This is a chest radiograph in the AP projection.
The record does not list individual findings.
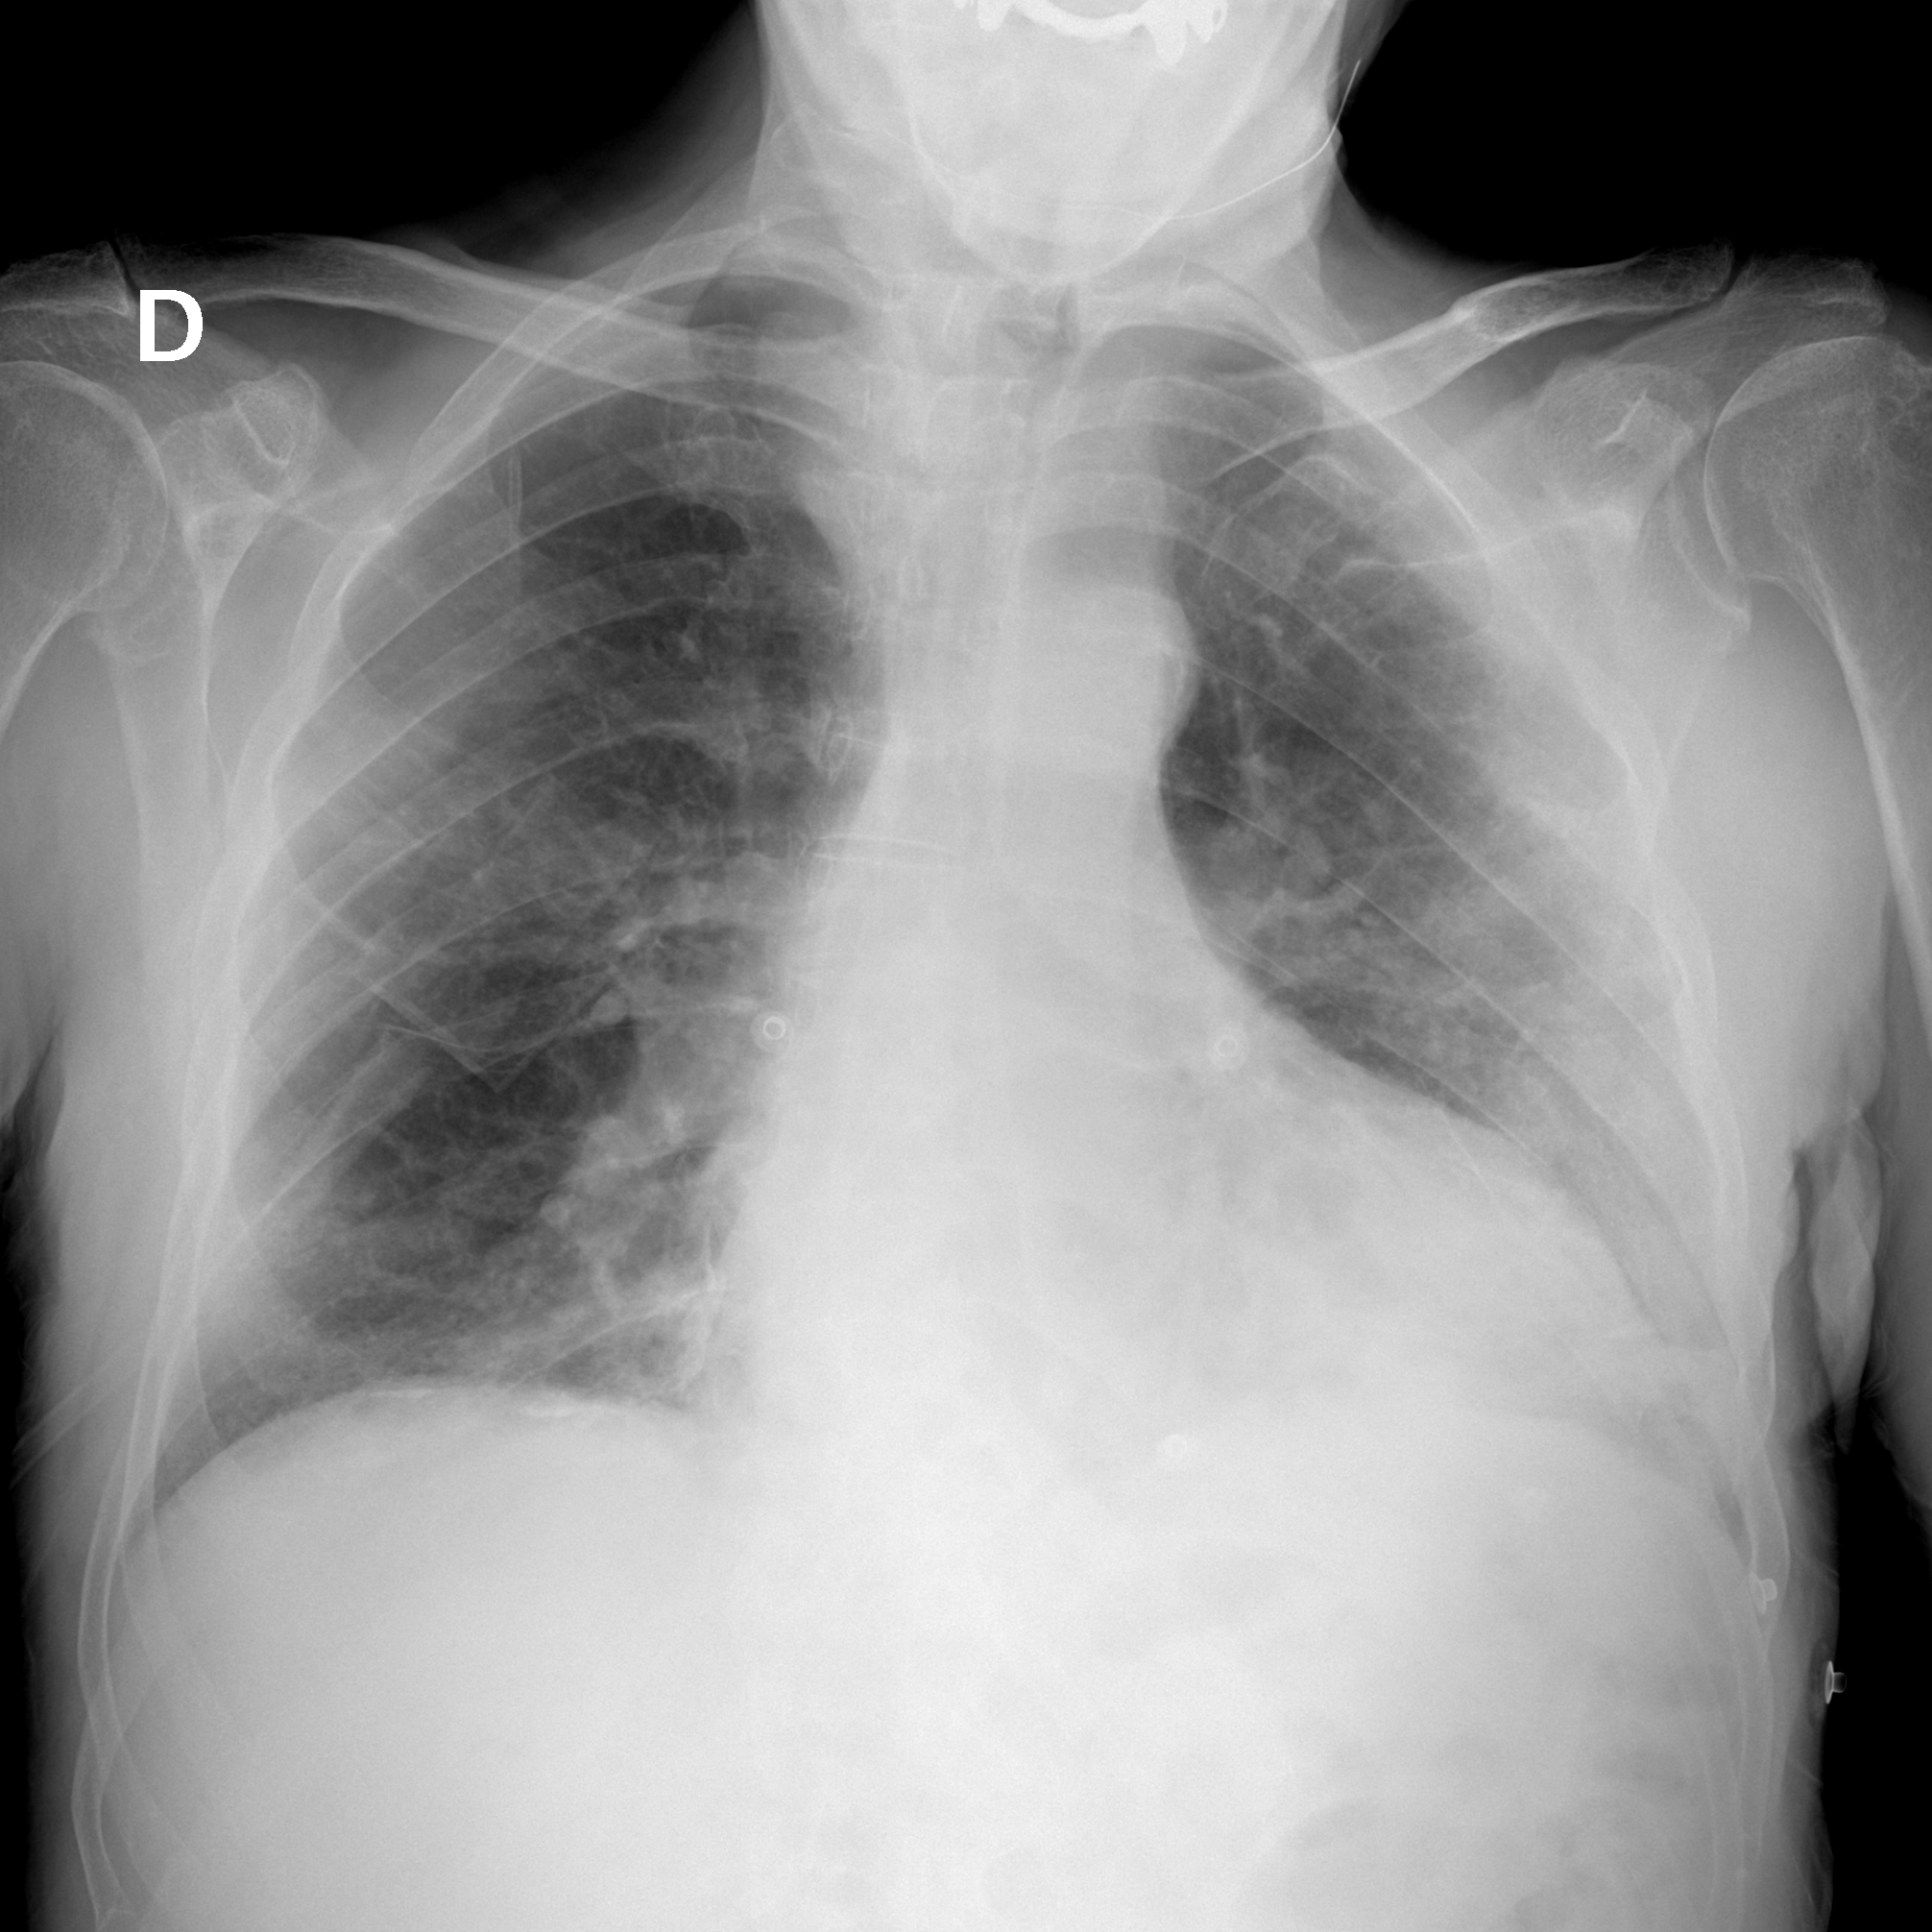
SARS-CoV-2 swab result: positive (virus detected)